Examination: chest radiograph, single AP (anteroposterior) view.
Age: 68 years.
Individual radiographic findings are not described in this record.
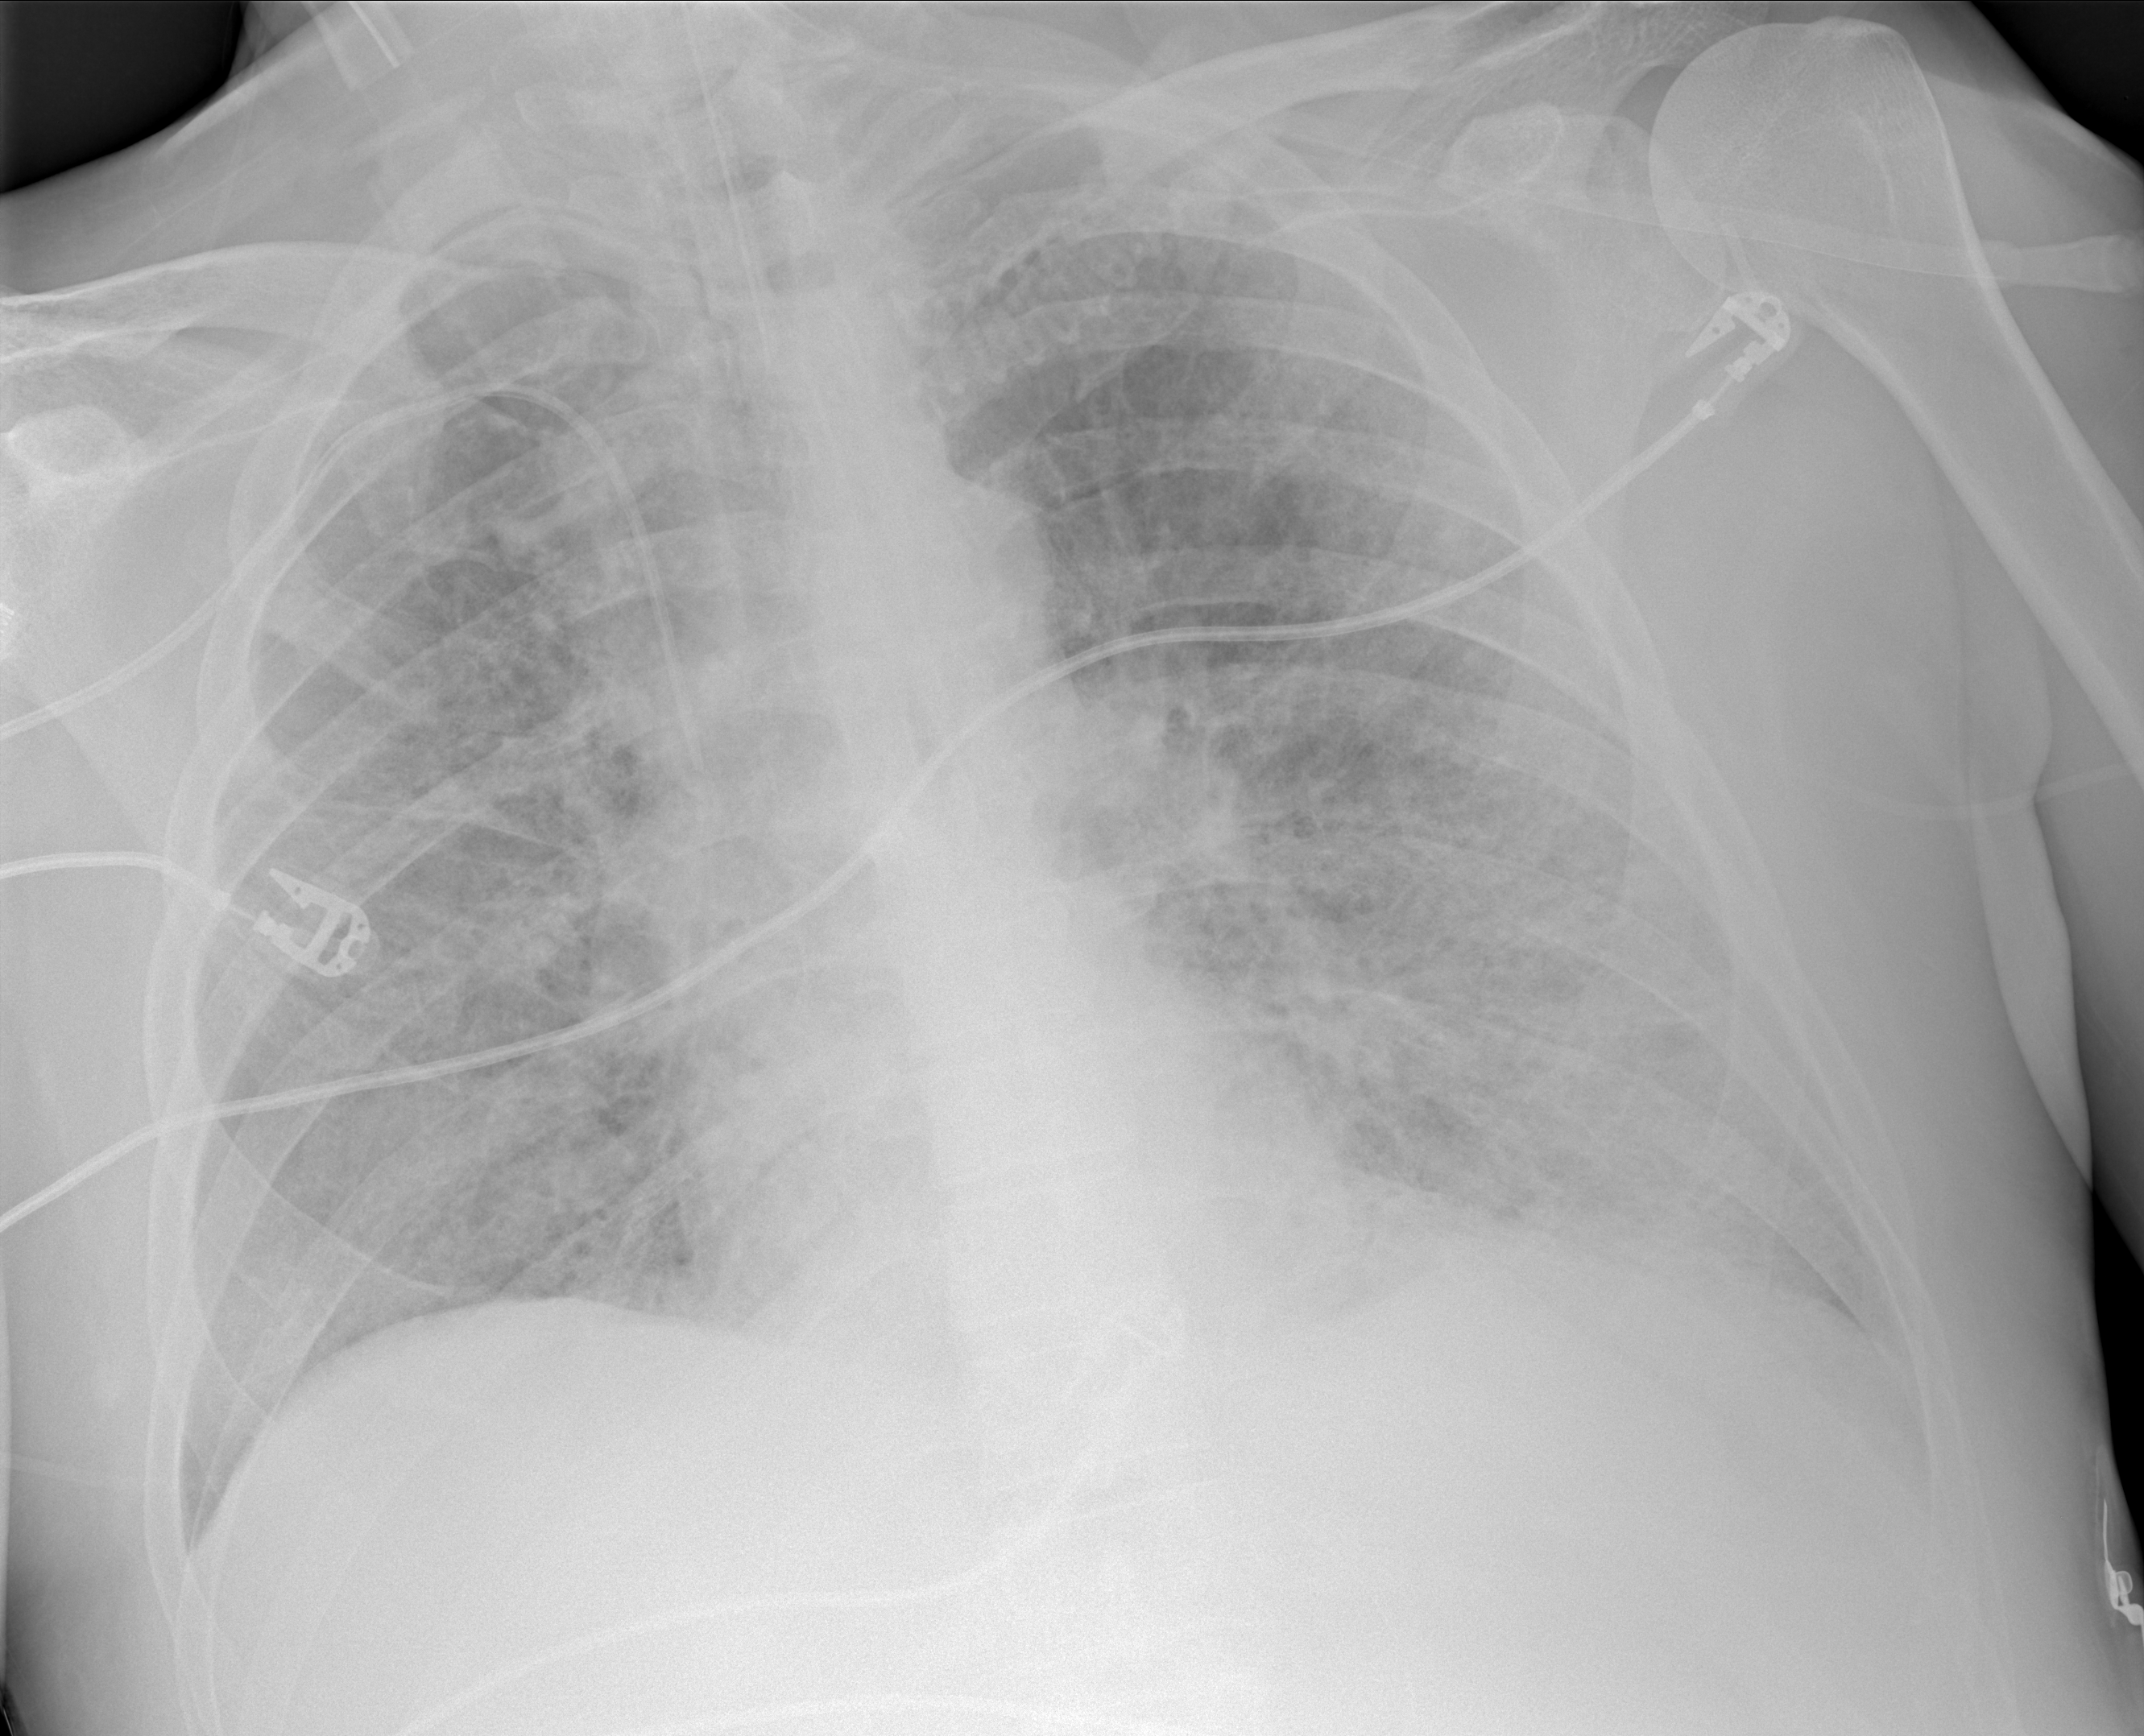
{
  "sex": "male",
  "covid19_swab": "positive (virus detected)",
  "radiologist_review": "radiological finding recorded"
}